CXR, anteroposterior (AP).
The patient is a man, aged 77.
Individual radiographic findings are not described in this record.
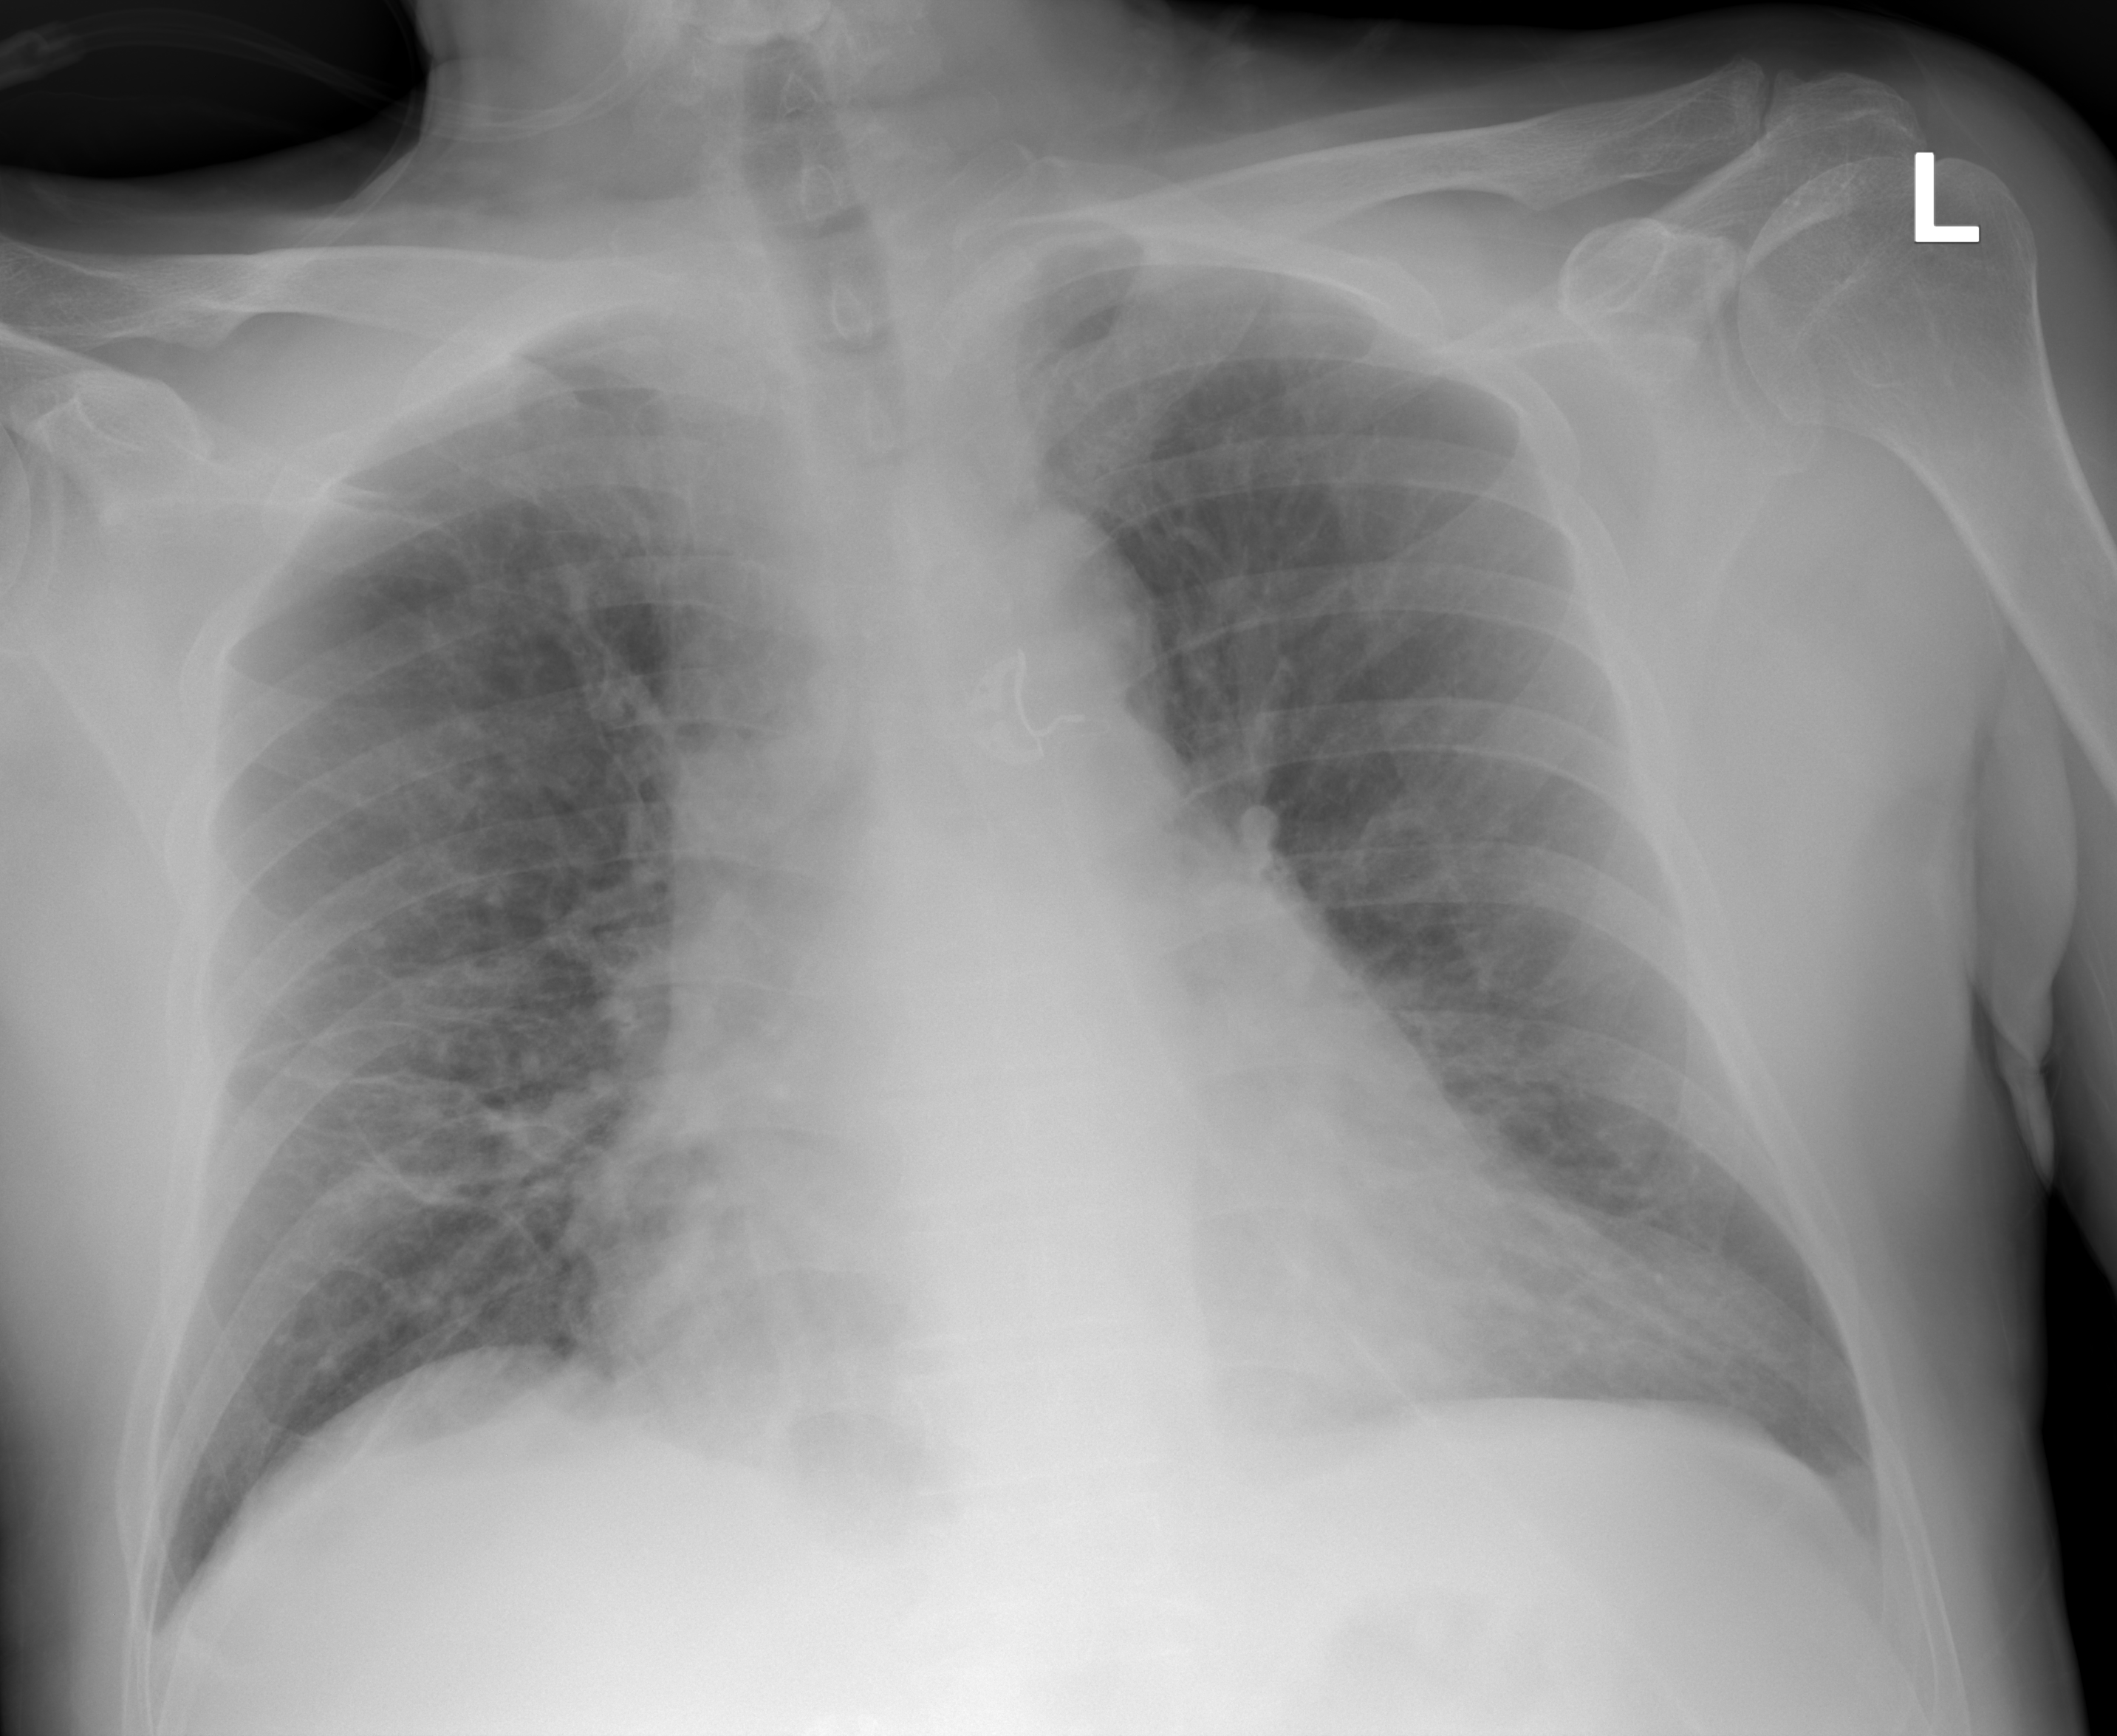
Laboratory testing of a nasopharyngeal swab was positive for SARS-CoV-2.
No apparent lung abnormality was recorded.